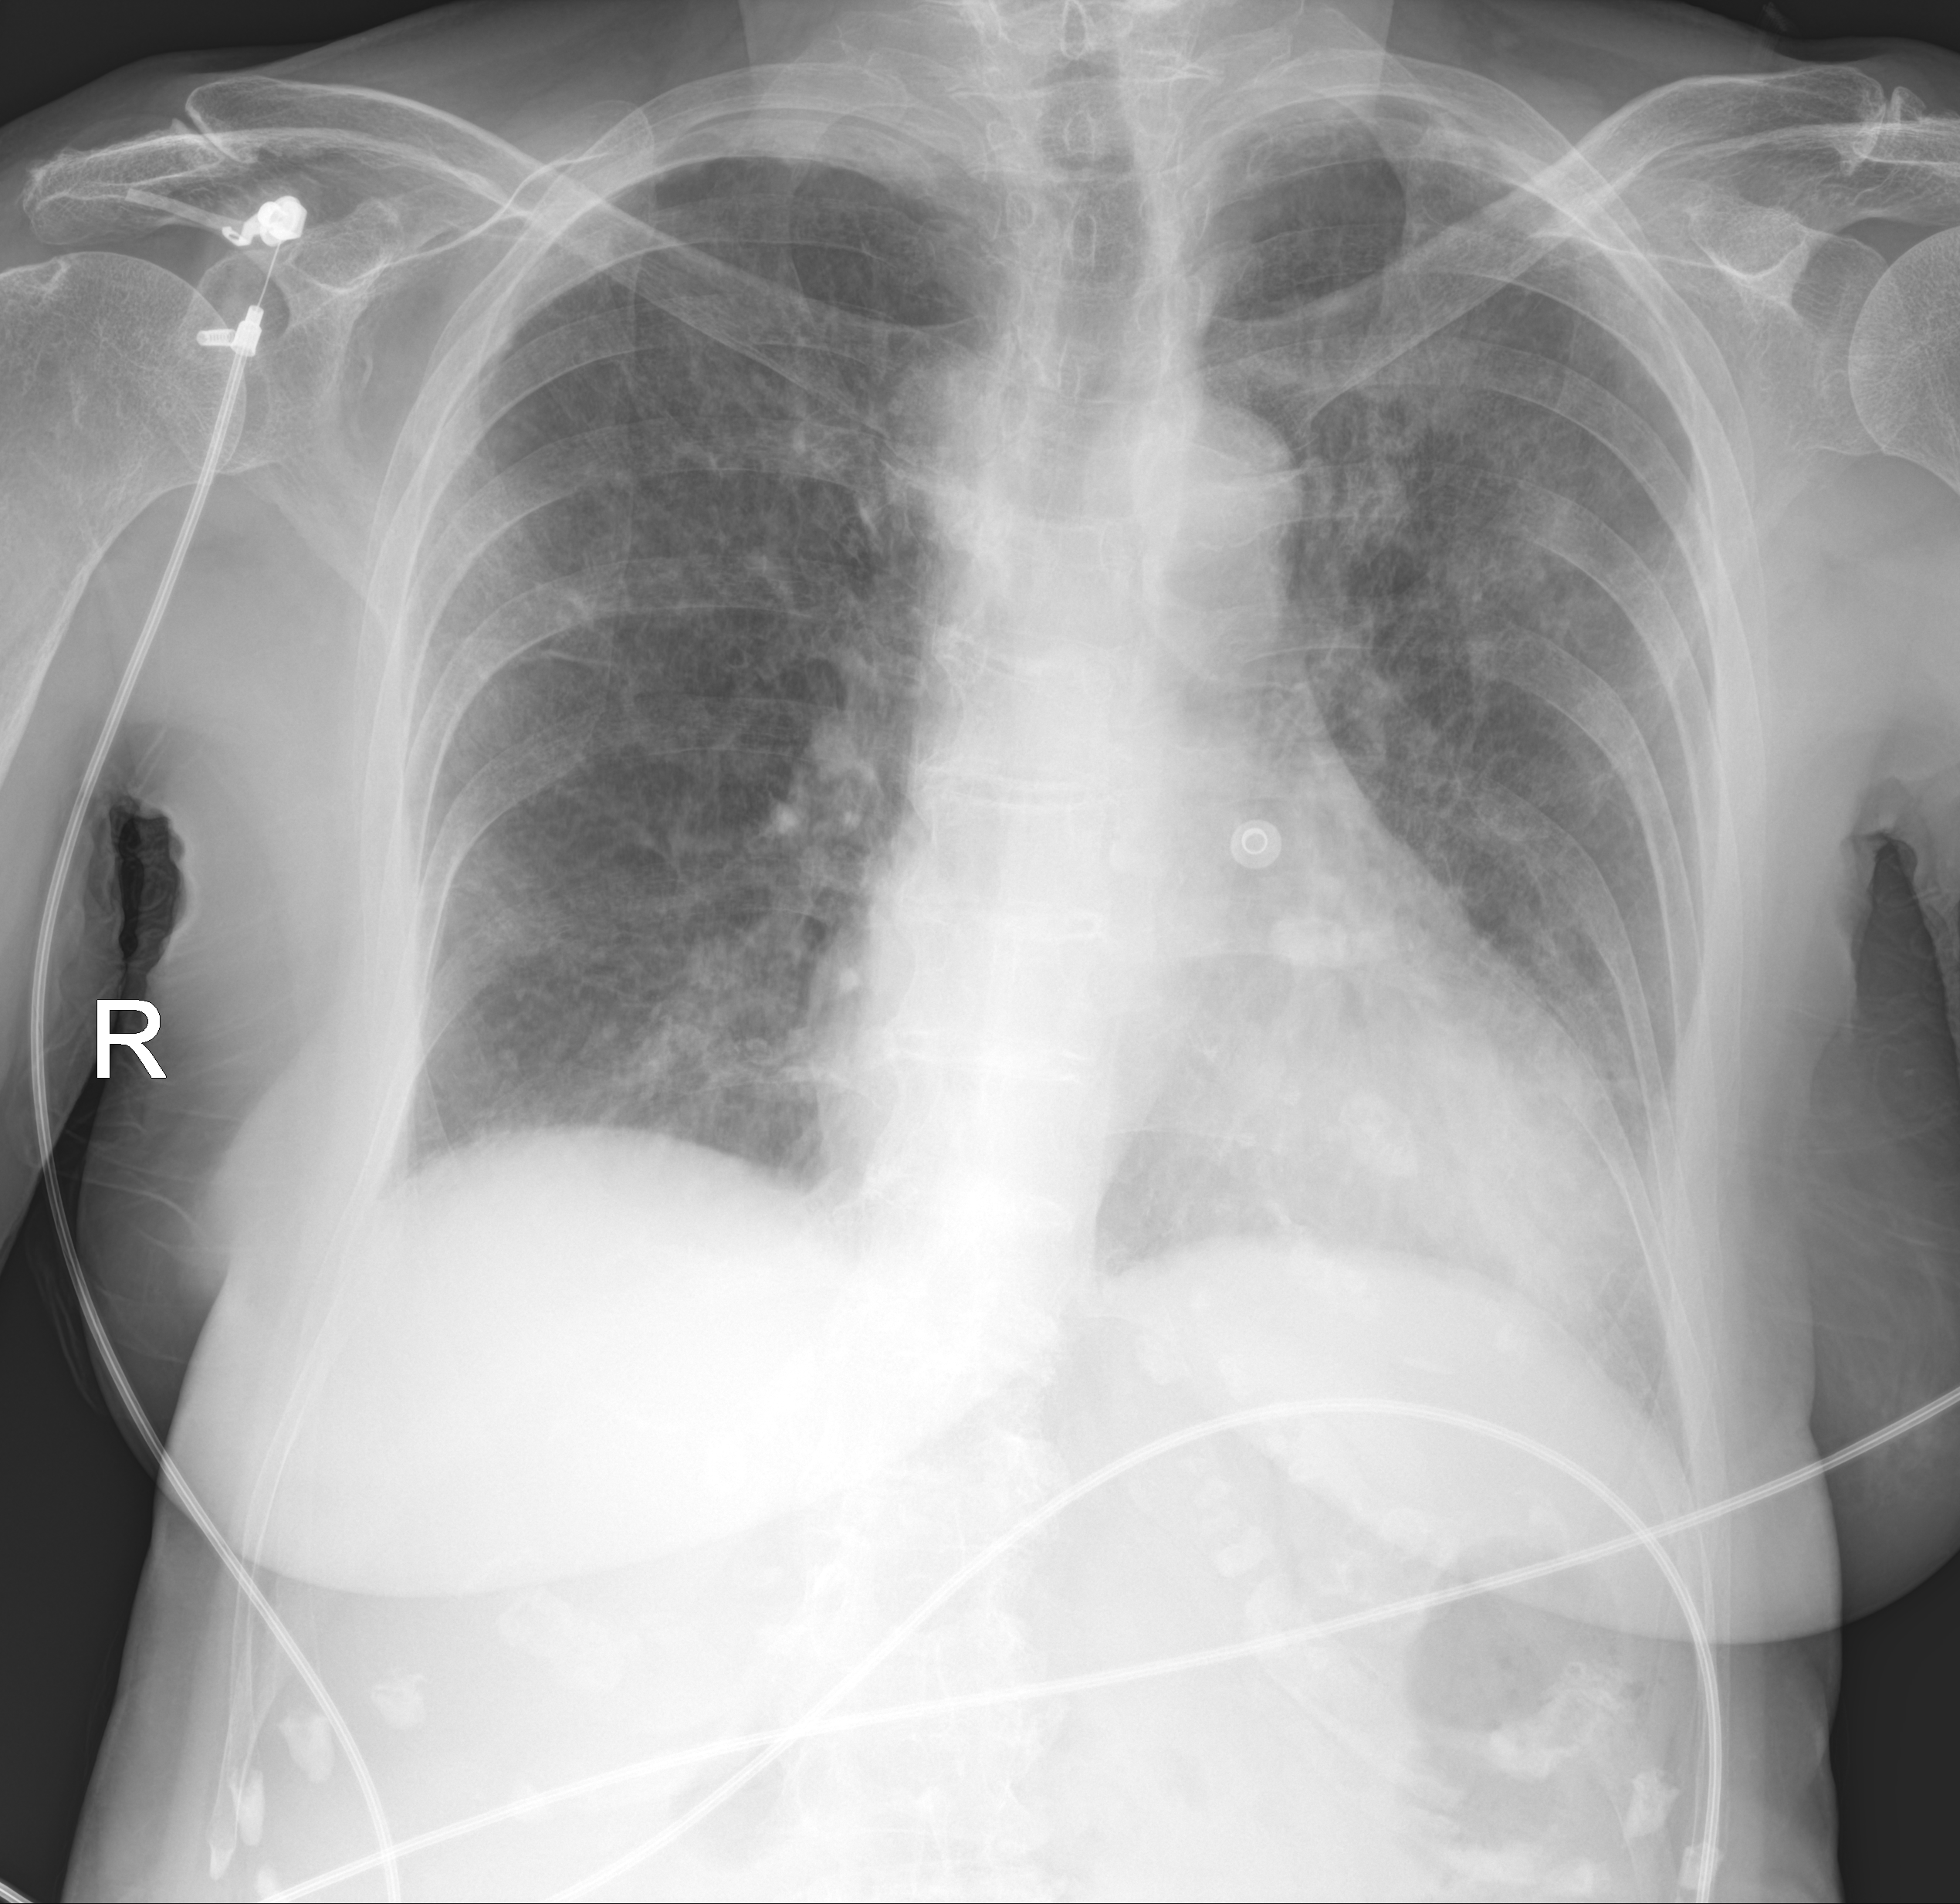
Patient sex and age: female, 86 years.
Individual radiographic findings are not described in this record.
This is a chest radiograph in the AP projection.
COVID-19 swab result:
Negative (virus not detected).